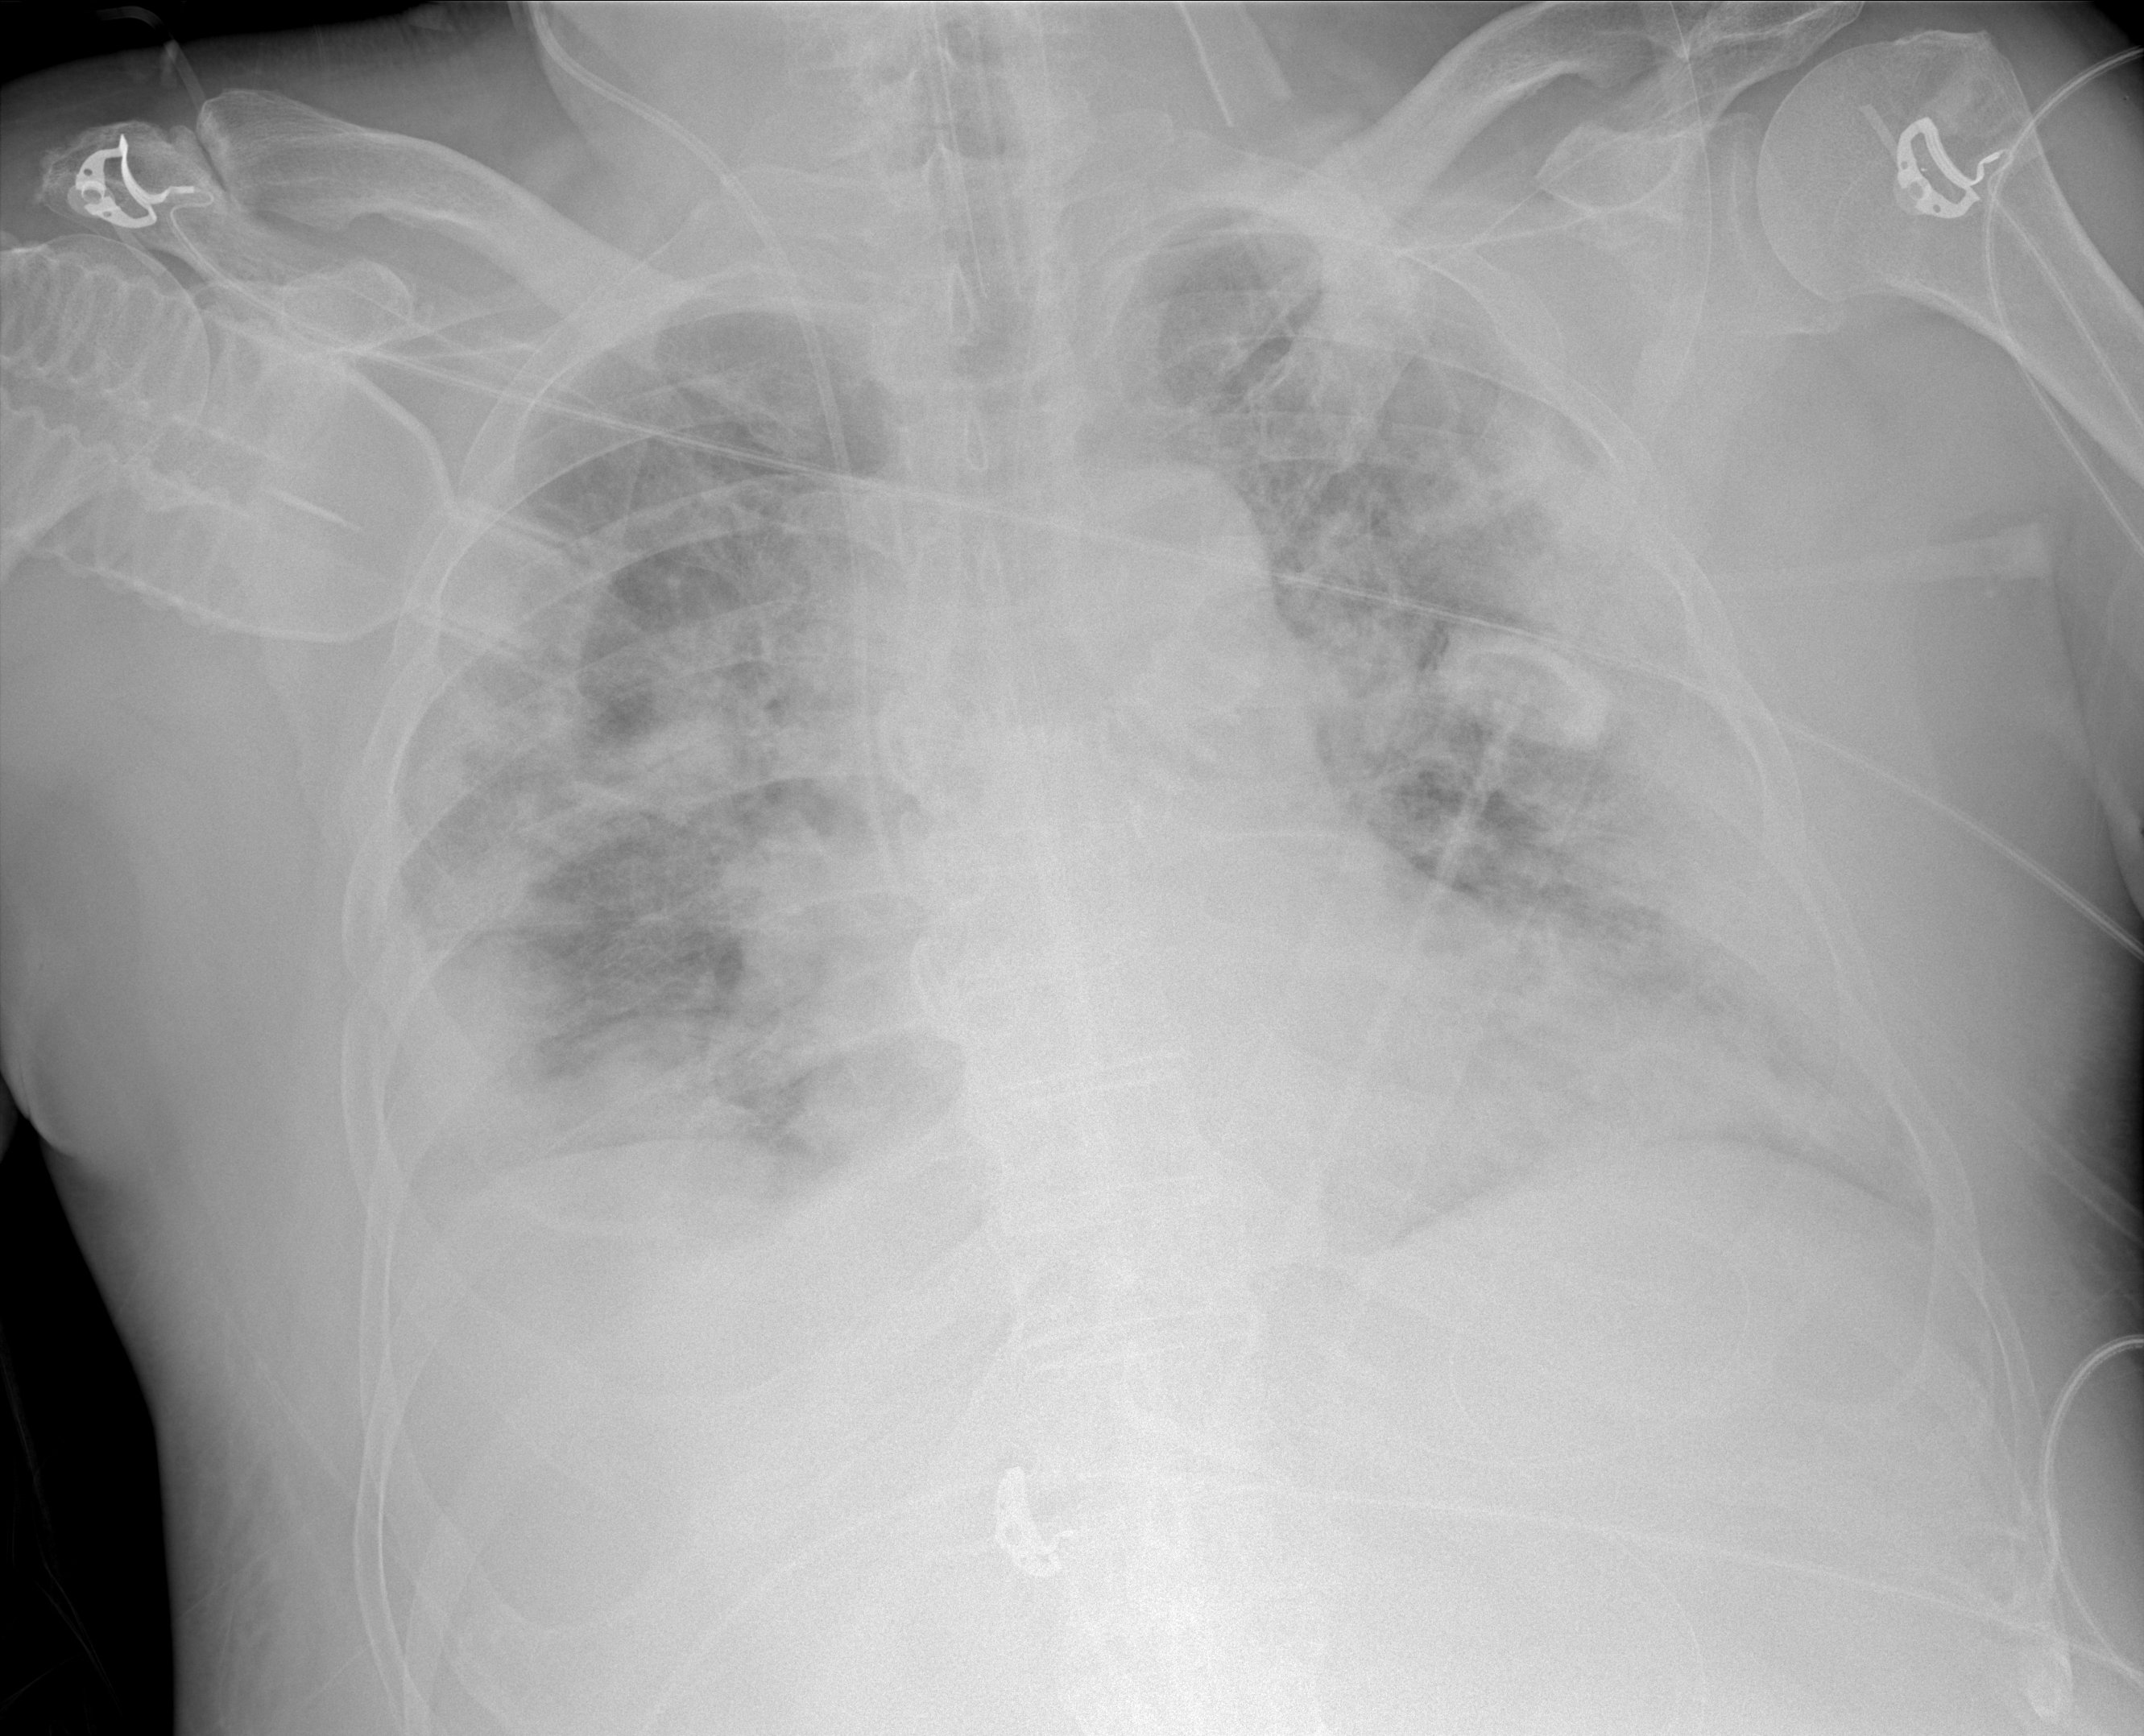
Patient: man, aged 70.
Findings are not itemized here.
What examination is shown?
Chest X-ray, AP (anteroposterior) projection.
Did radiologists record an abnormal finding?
Yes. The examination was labelled abnormal by radiologists.
Laboratory testing of a nasopharyngeal swab was positive for SARS-CoV-2.